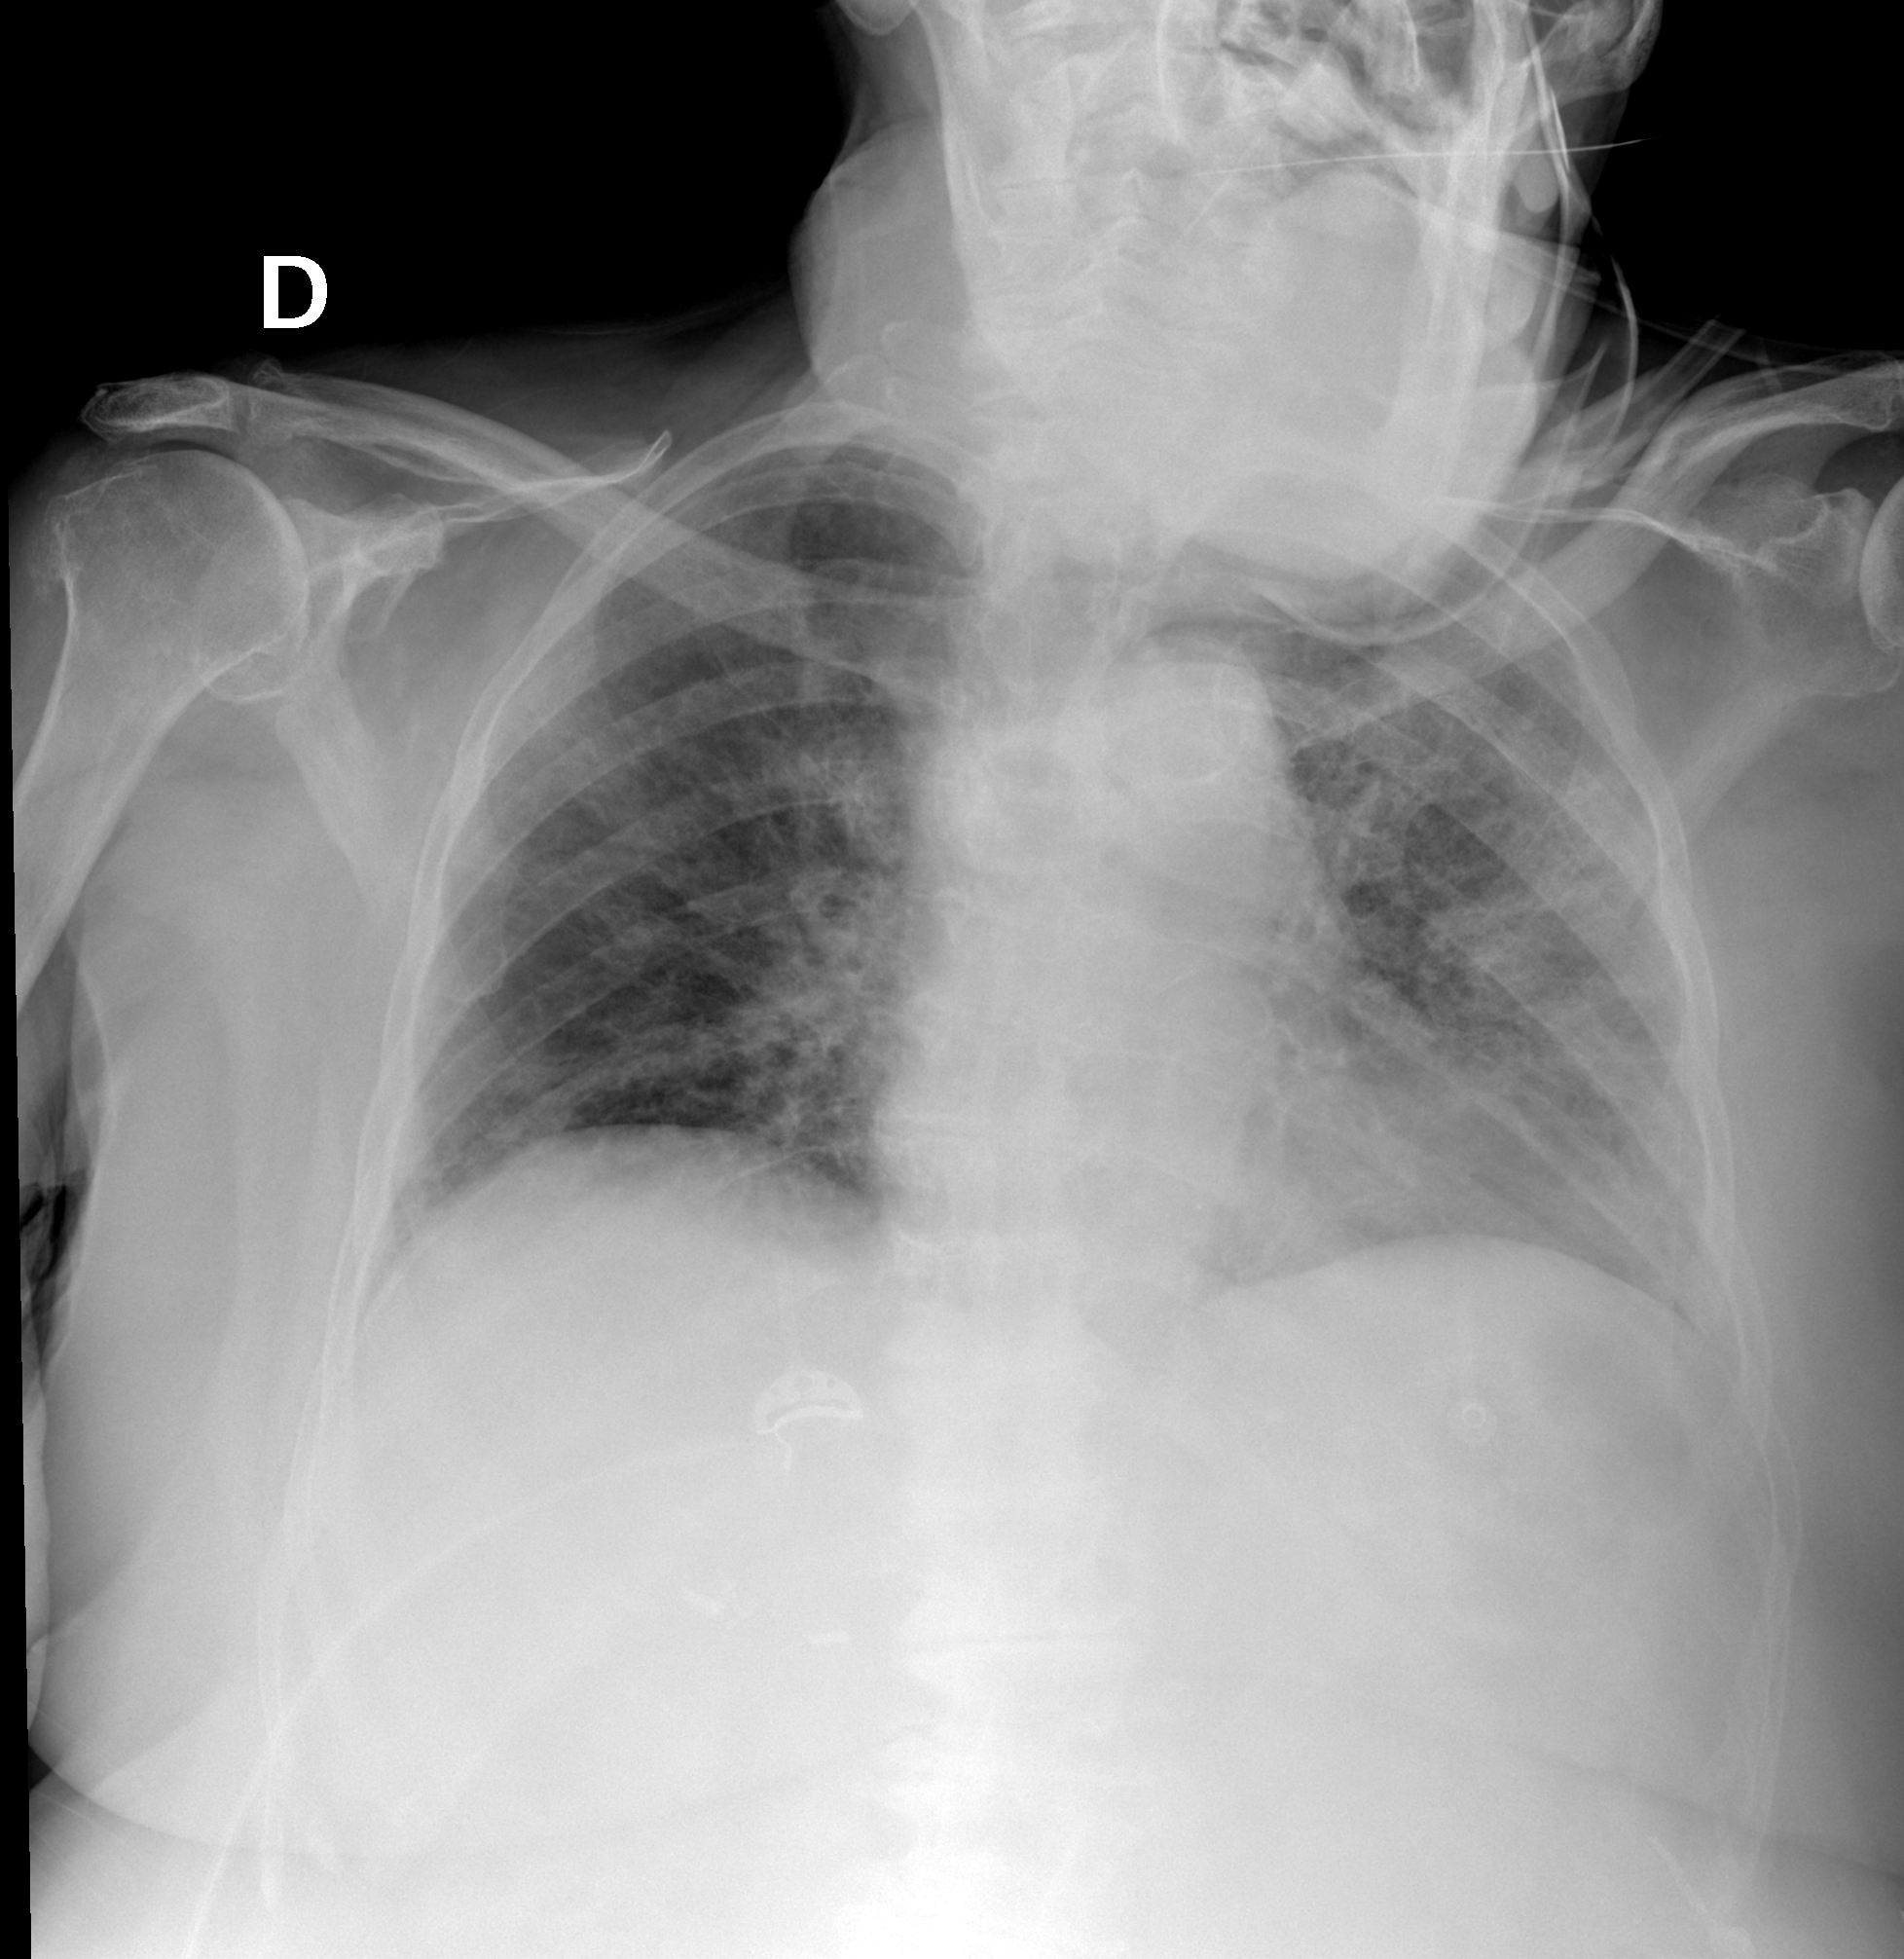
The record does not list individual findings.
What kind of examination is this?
This is a chest radiograph in the AP projection.
The patient tested positive for COVID-19 on a nasopharyngeal swab.